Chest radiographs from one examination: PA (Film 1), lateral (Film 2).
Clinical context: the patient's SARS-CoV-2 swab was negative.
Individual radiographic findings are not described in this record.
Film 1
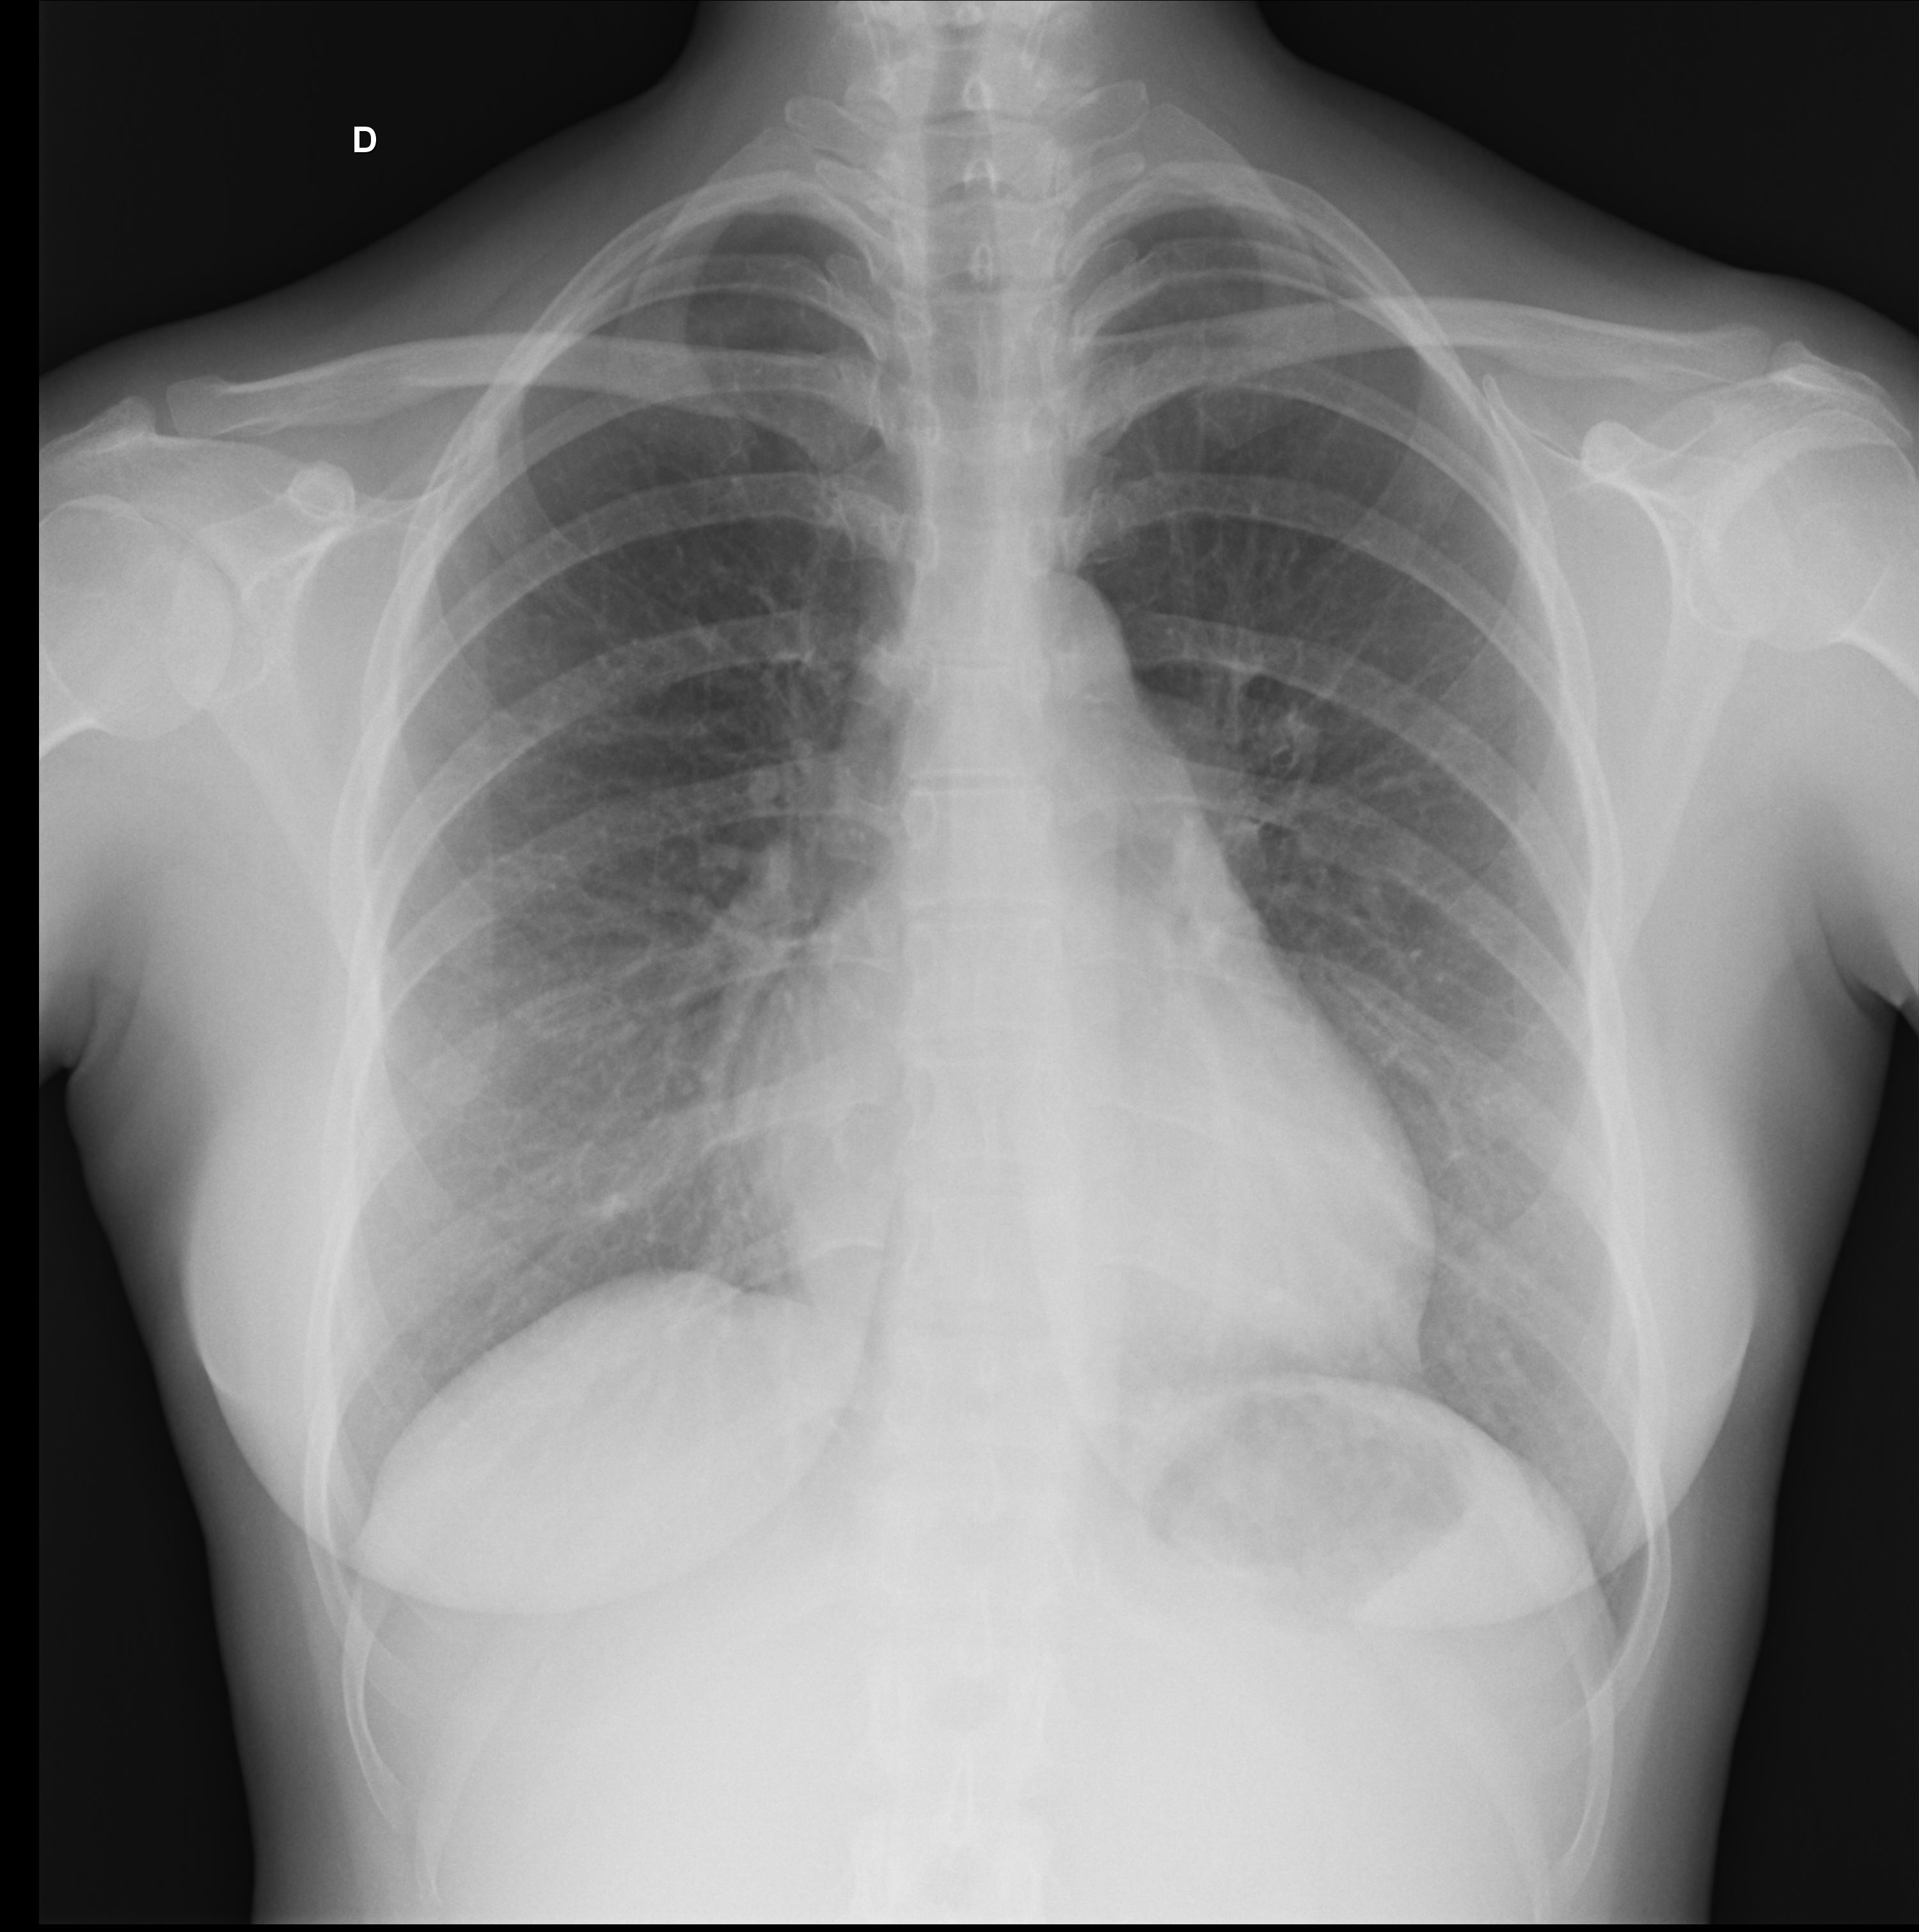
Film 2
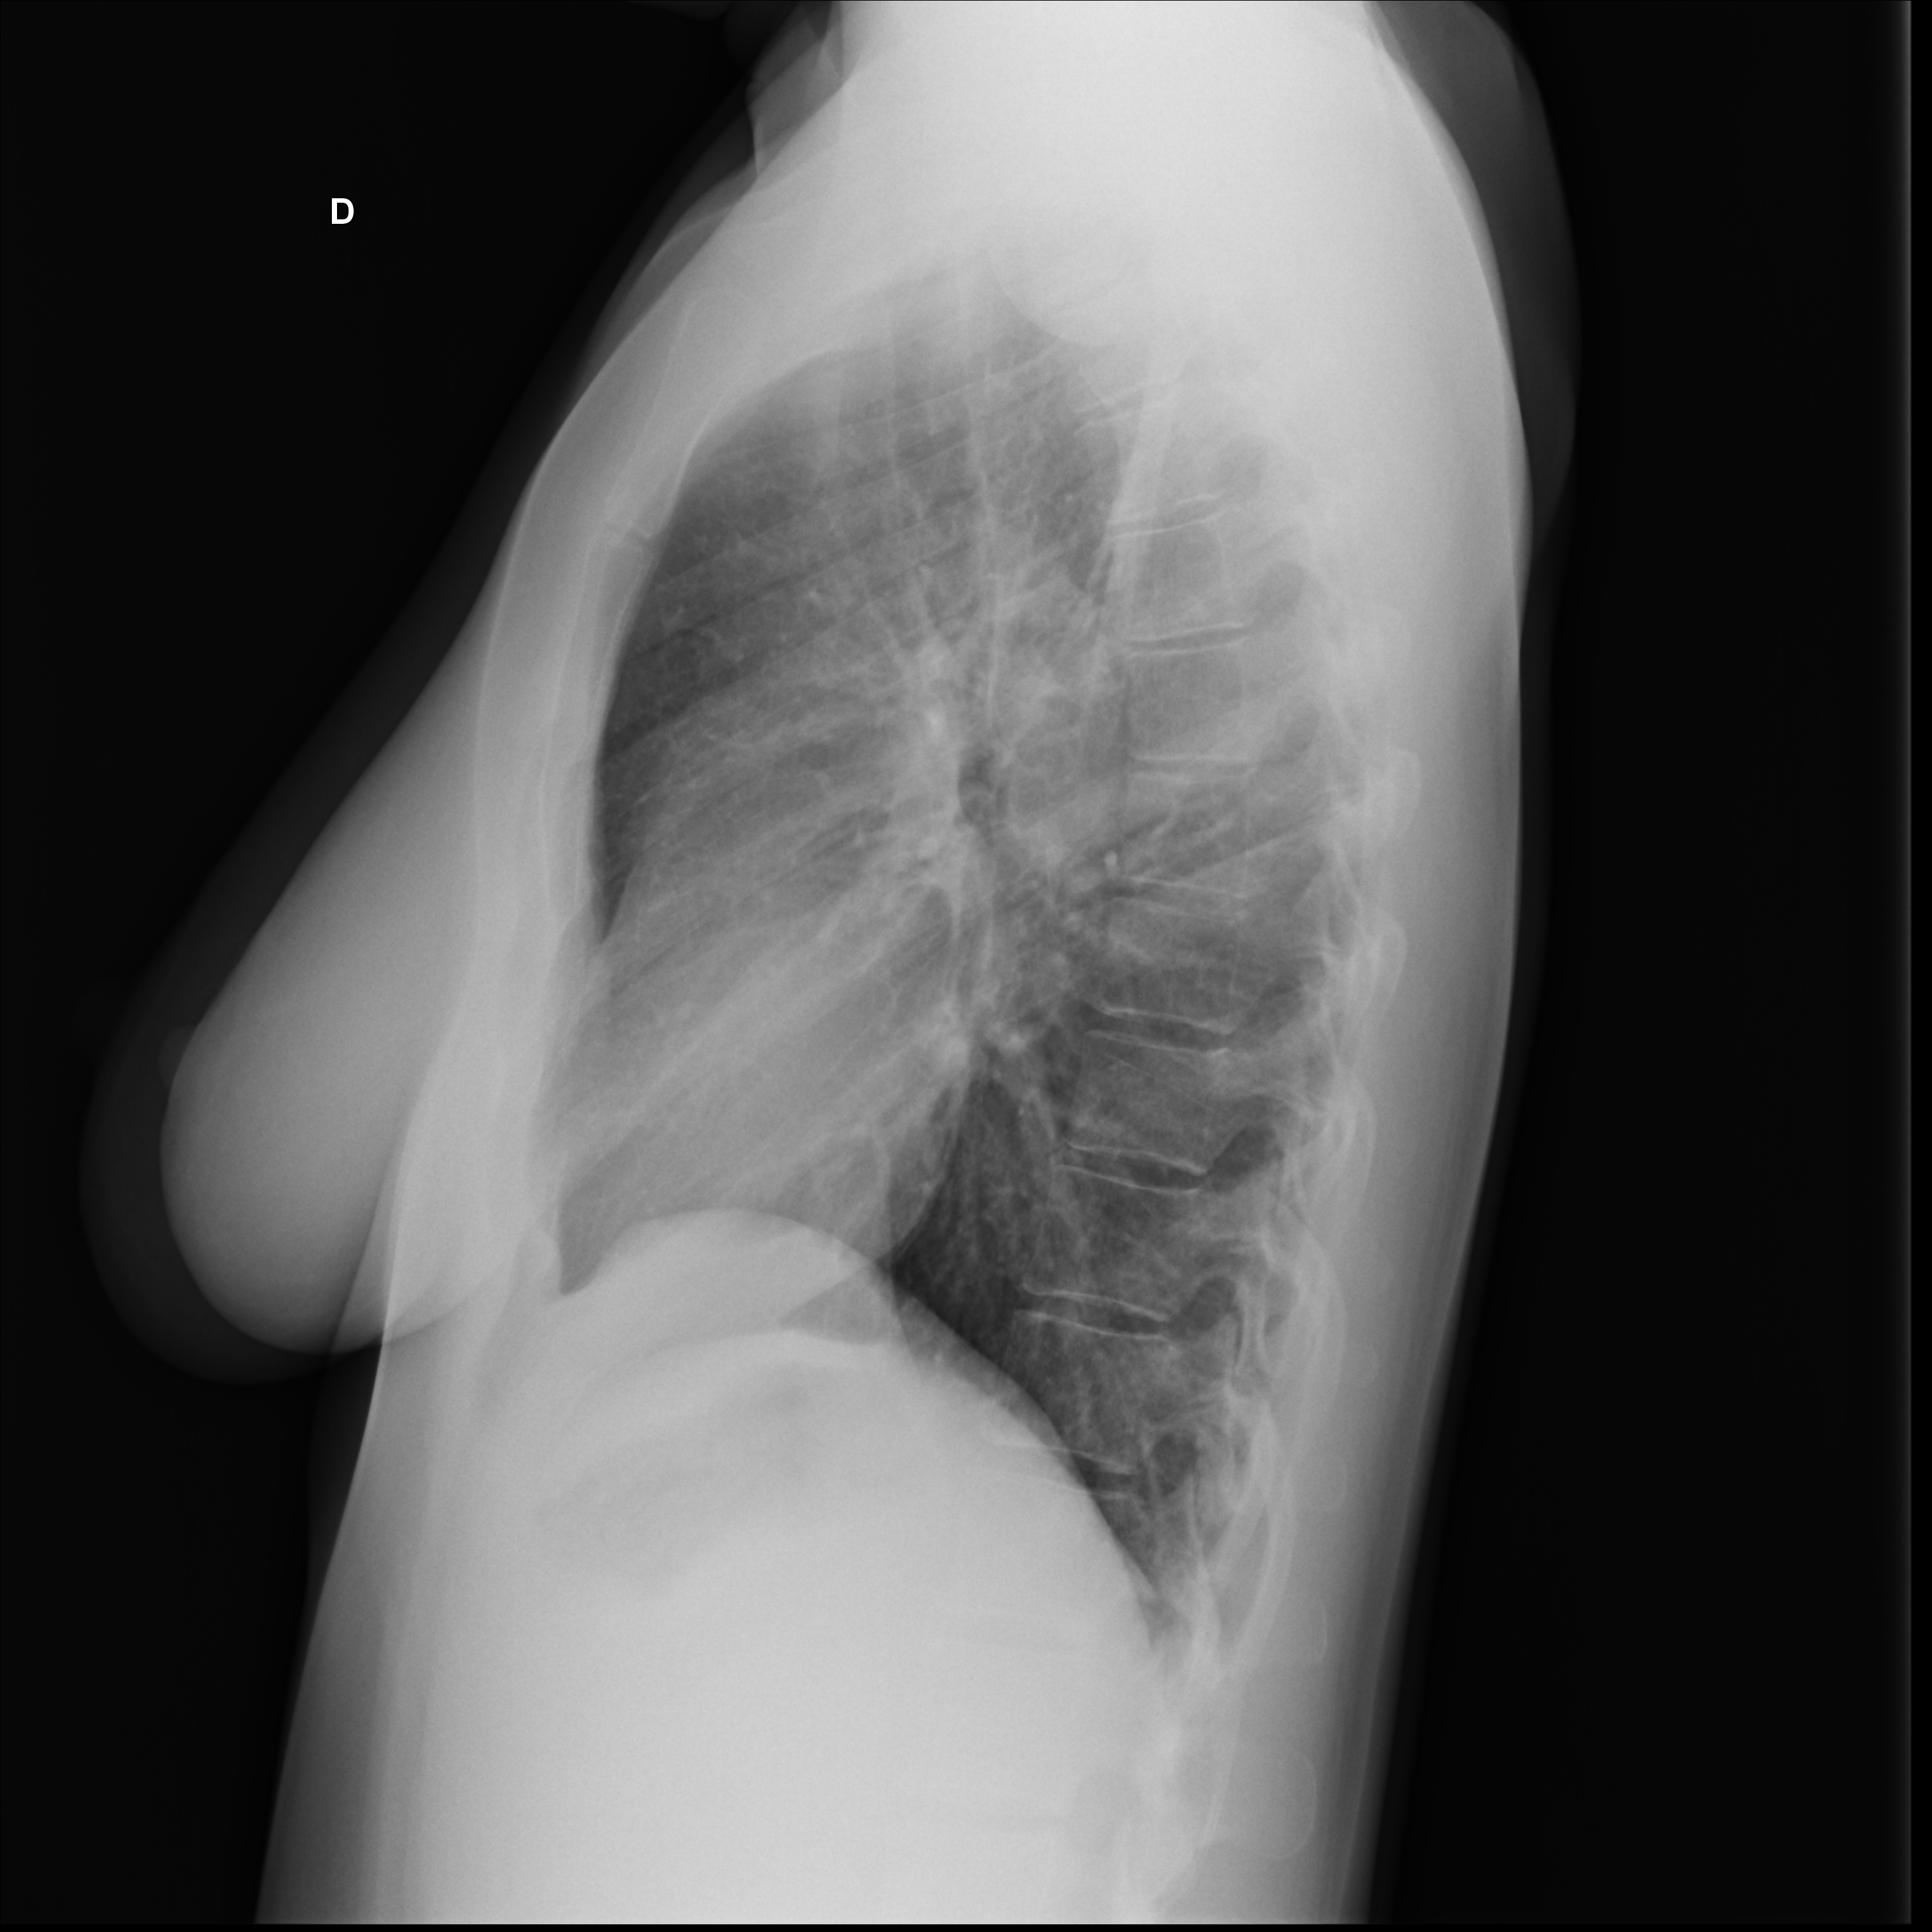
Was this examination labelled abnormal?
No. No apparent lung pathology was recorded.